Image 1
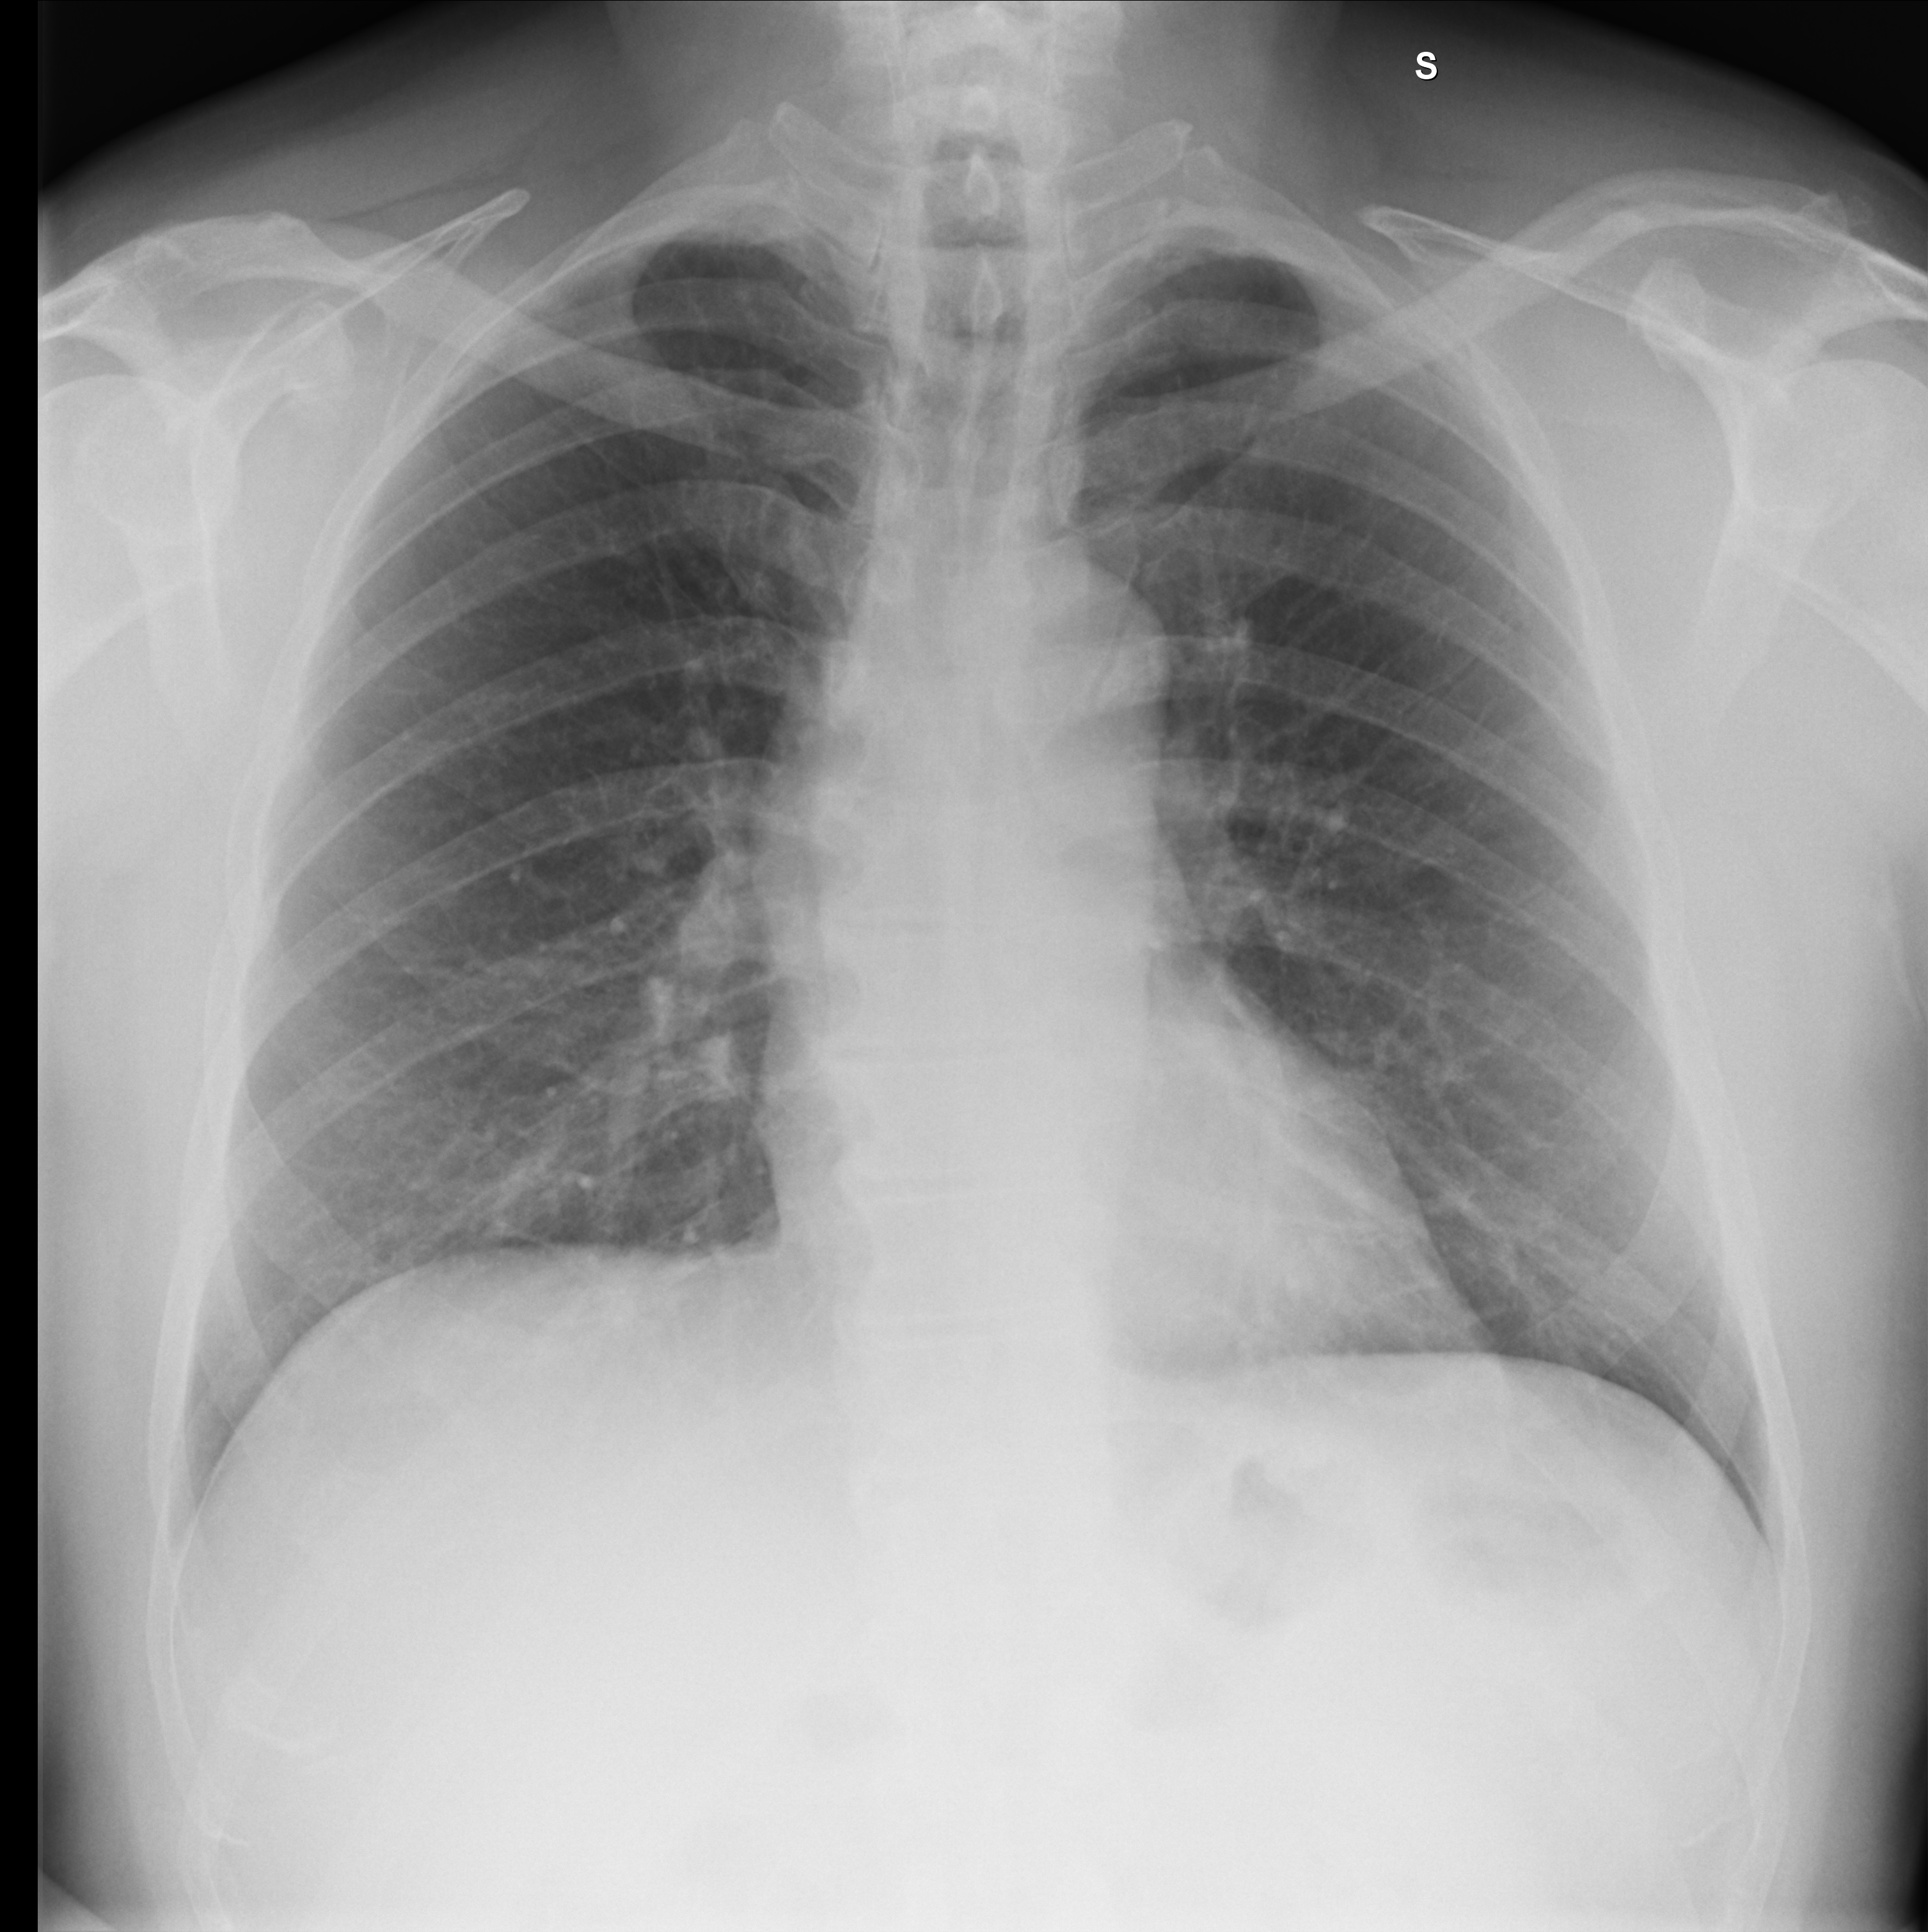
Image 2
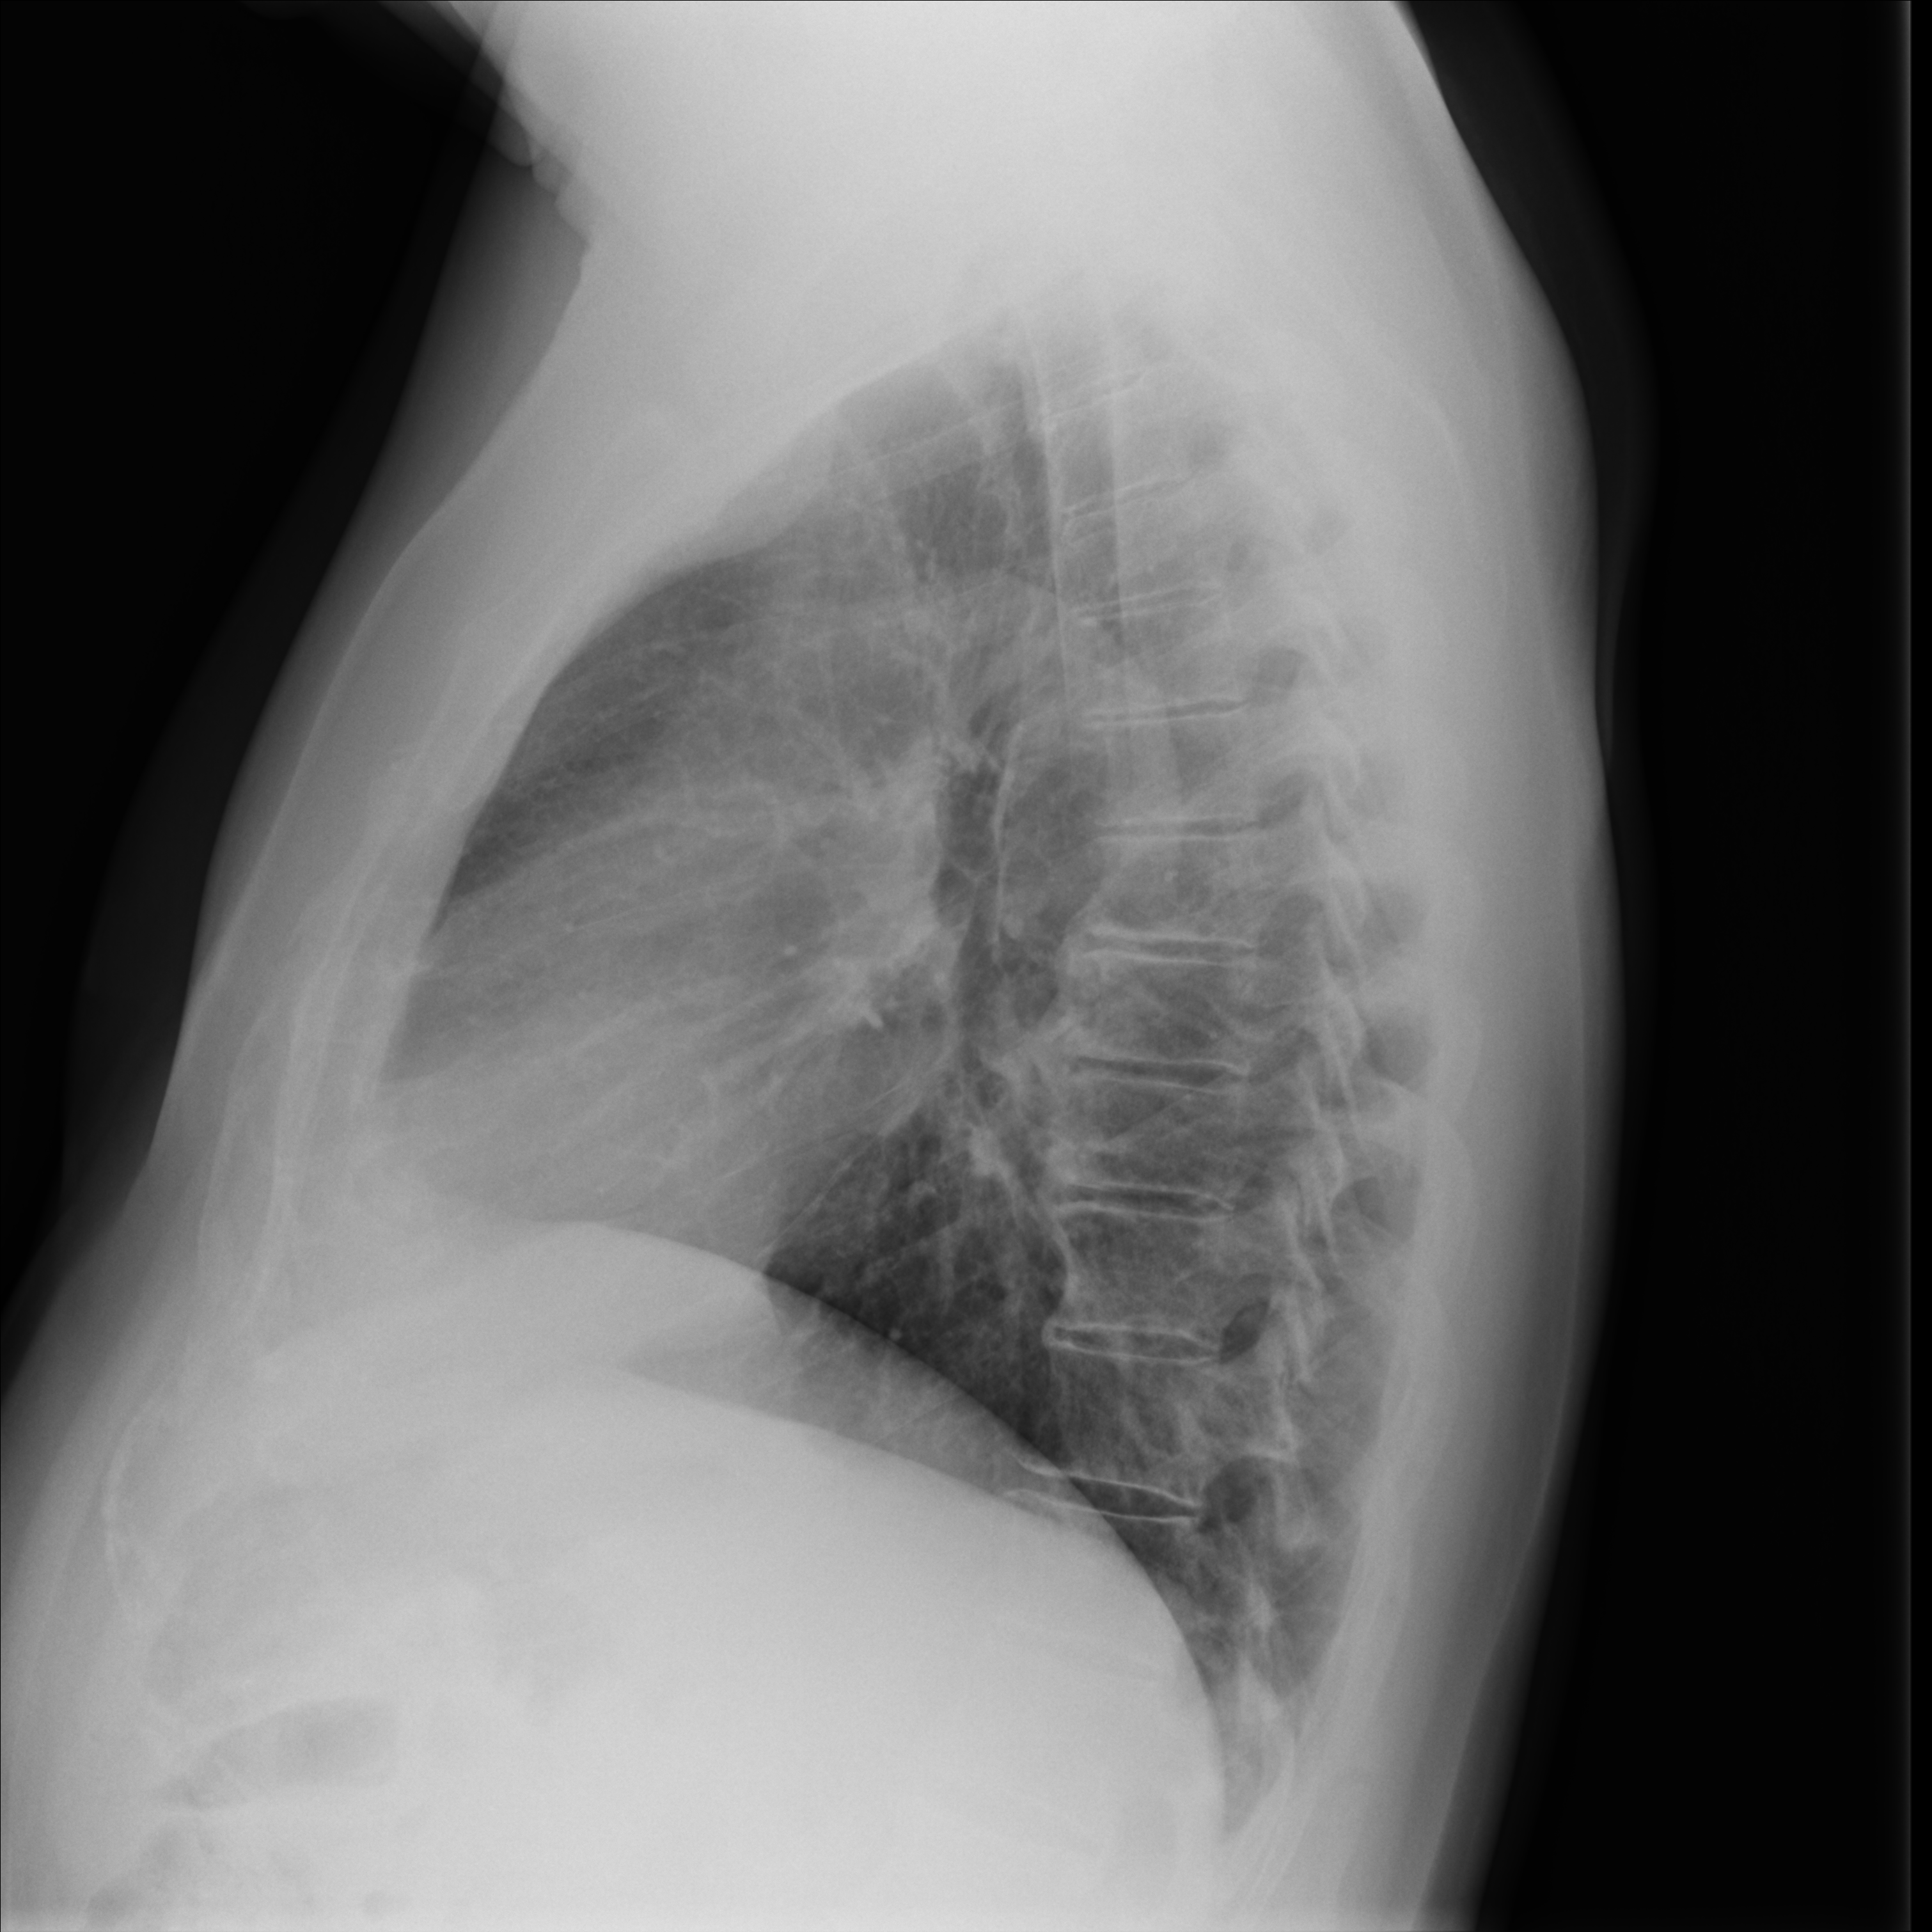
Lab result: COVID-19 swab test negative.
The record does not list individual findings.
Examination: CXR
Projection: PA (Image 1), lateral (Image 2)
Recorded assessment: no apparent lung finding recorded